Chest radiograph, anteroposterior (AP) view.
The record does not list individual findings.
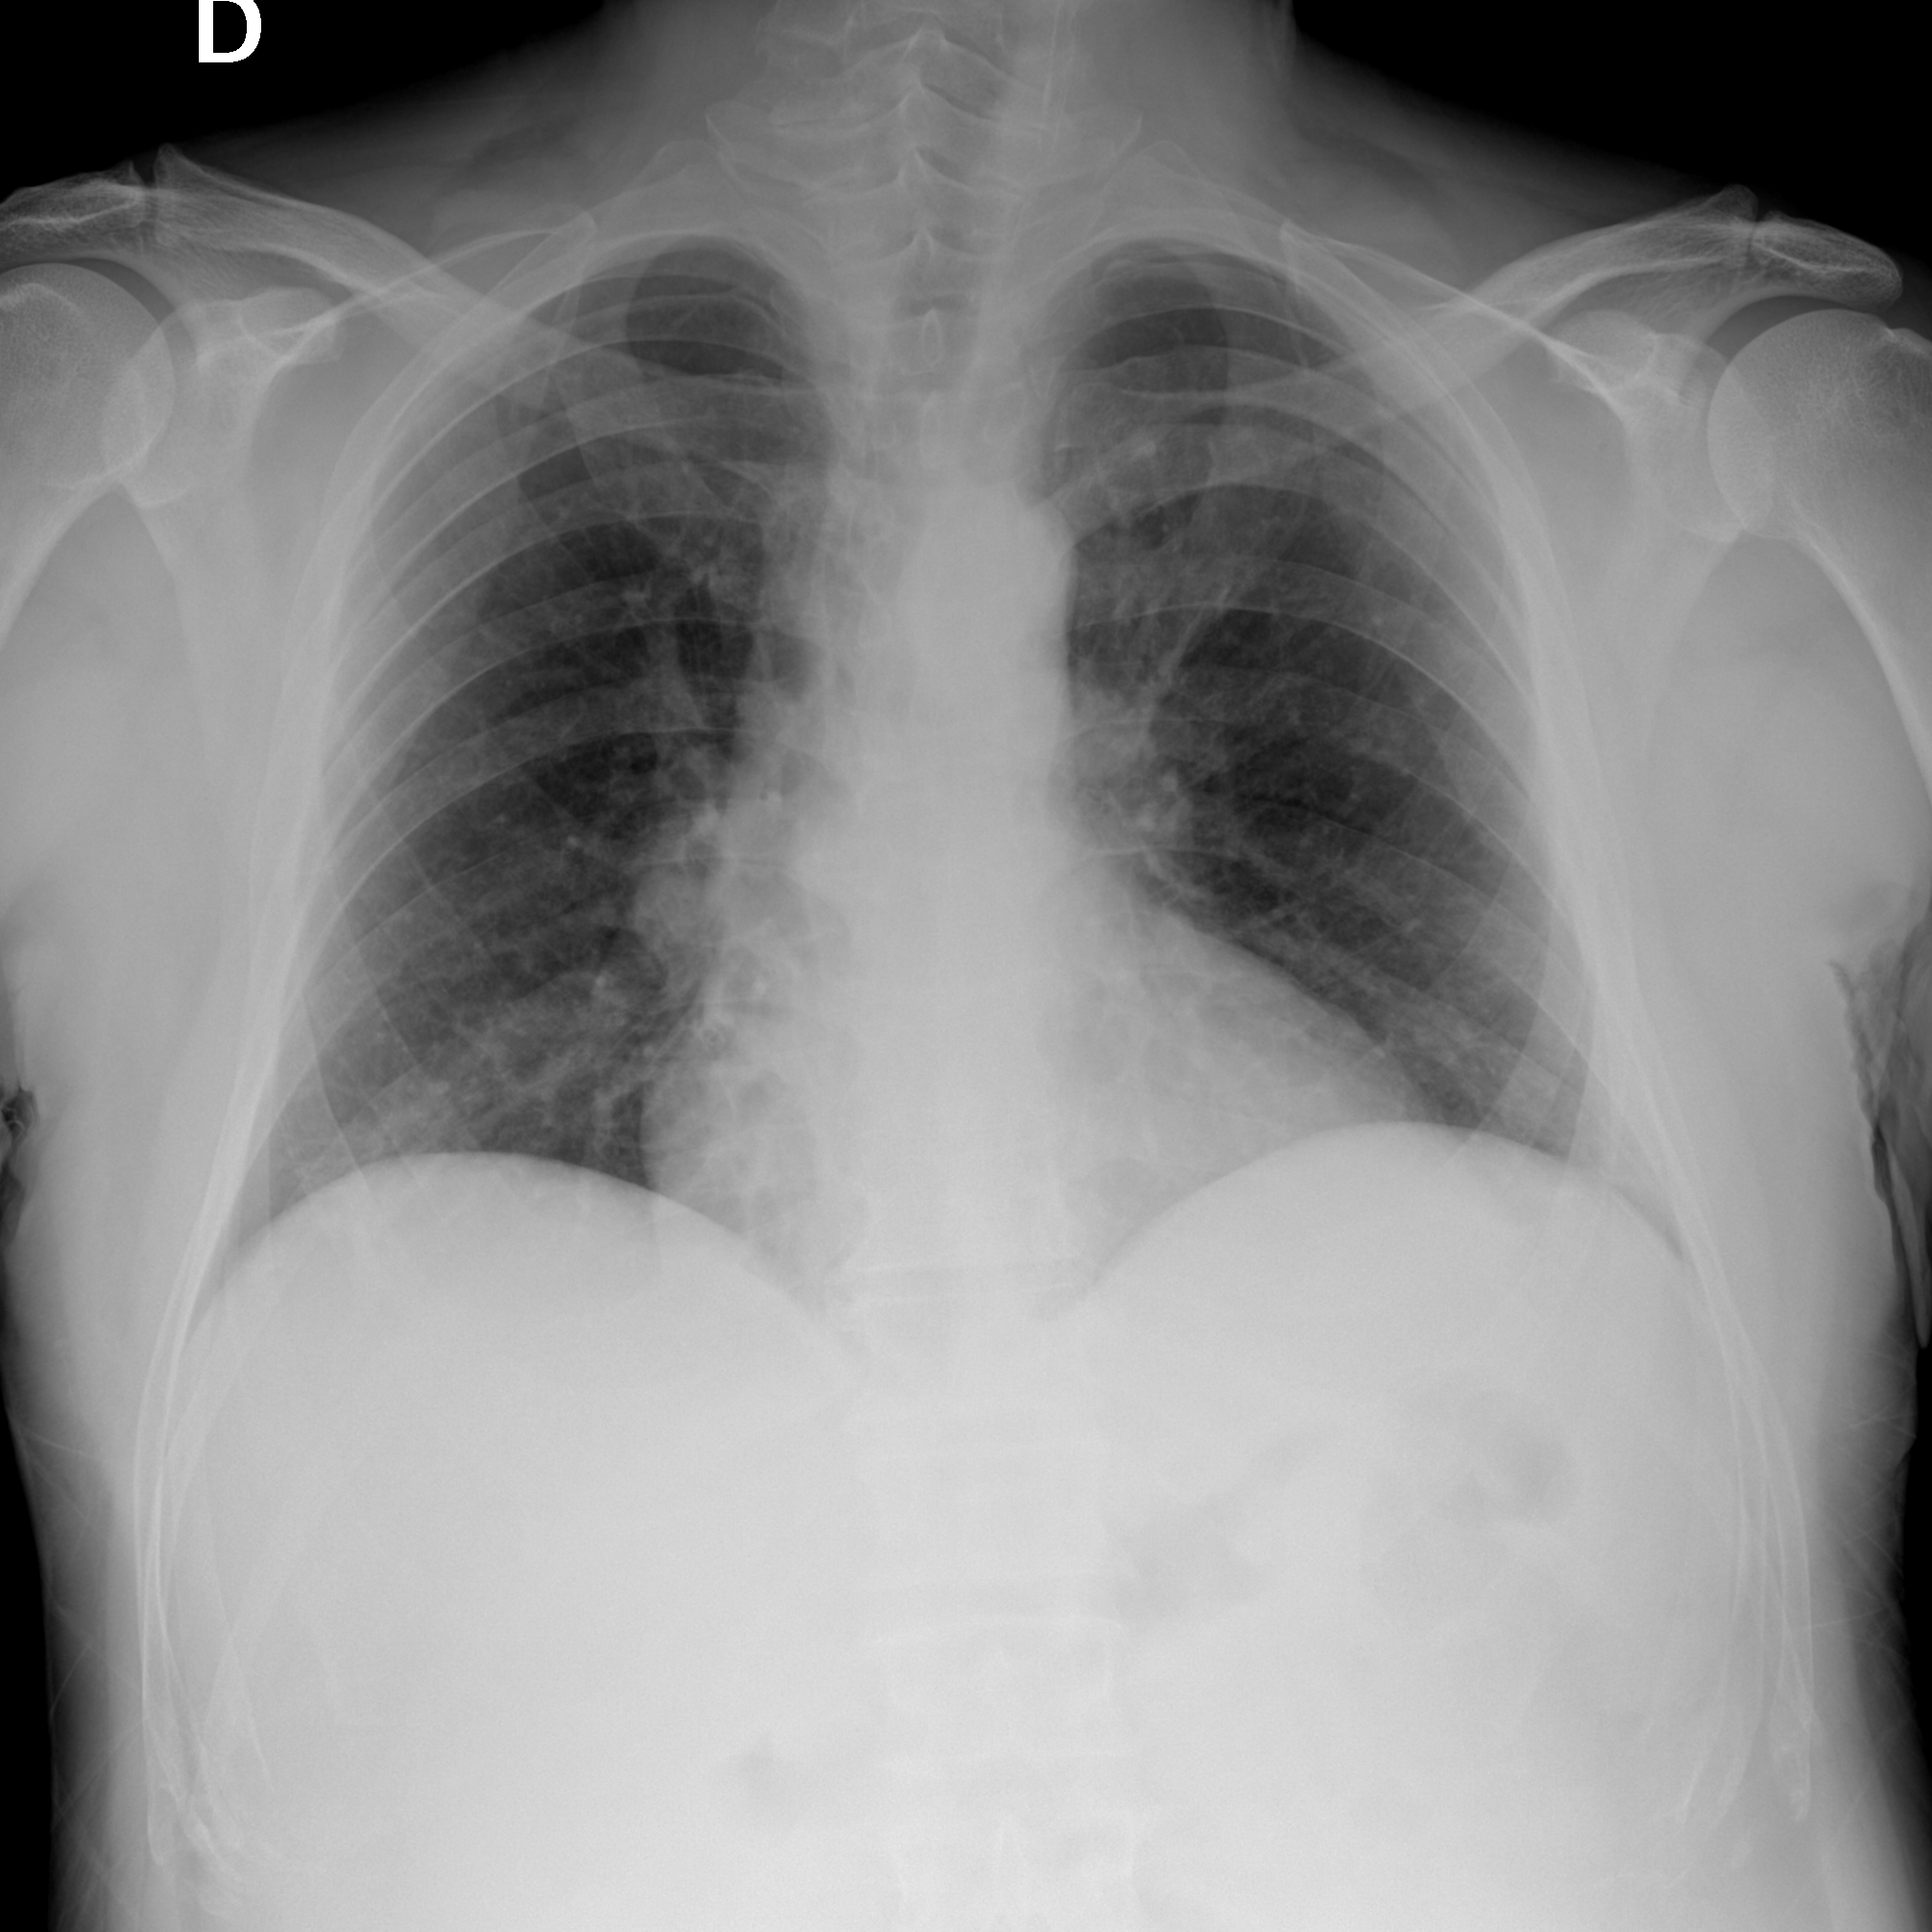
The patient tested positive for COVID-19 on a nasopharyngeal swab.